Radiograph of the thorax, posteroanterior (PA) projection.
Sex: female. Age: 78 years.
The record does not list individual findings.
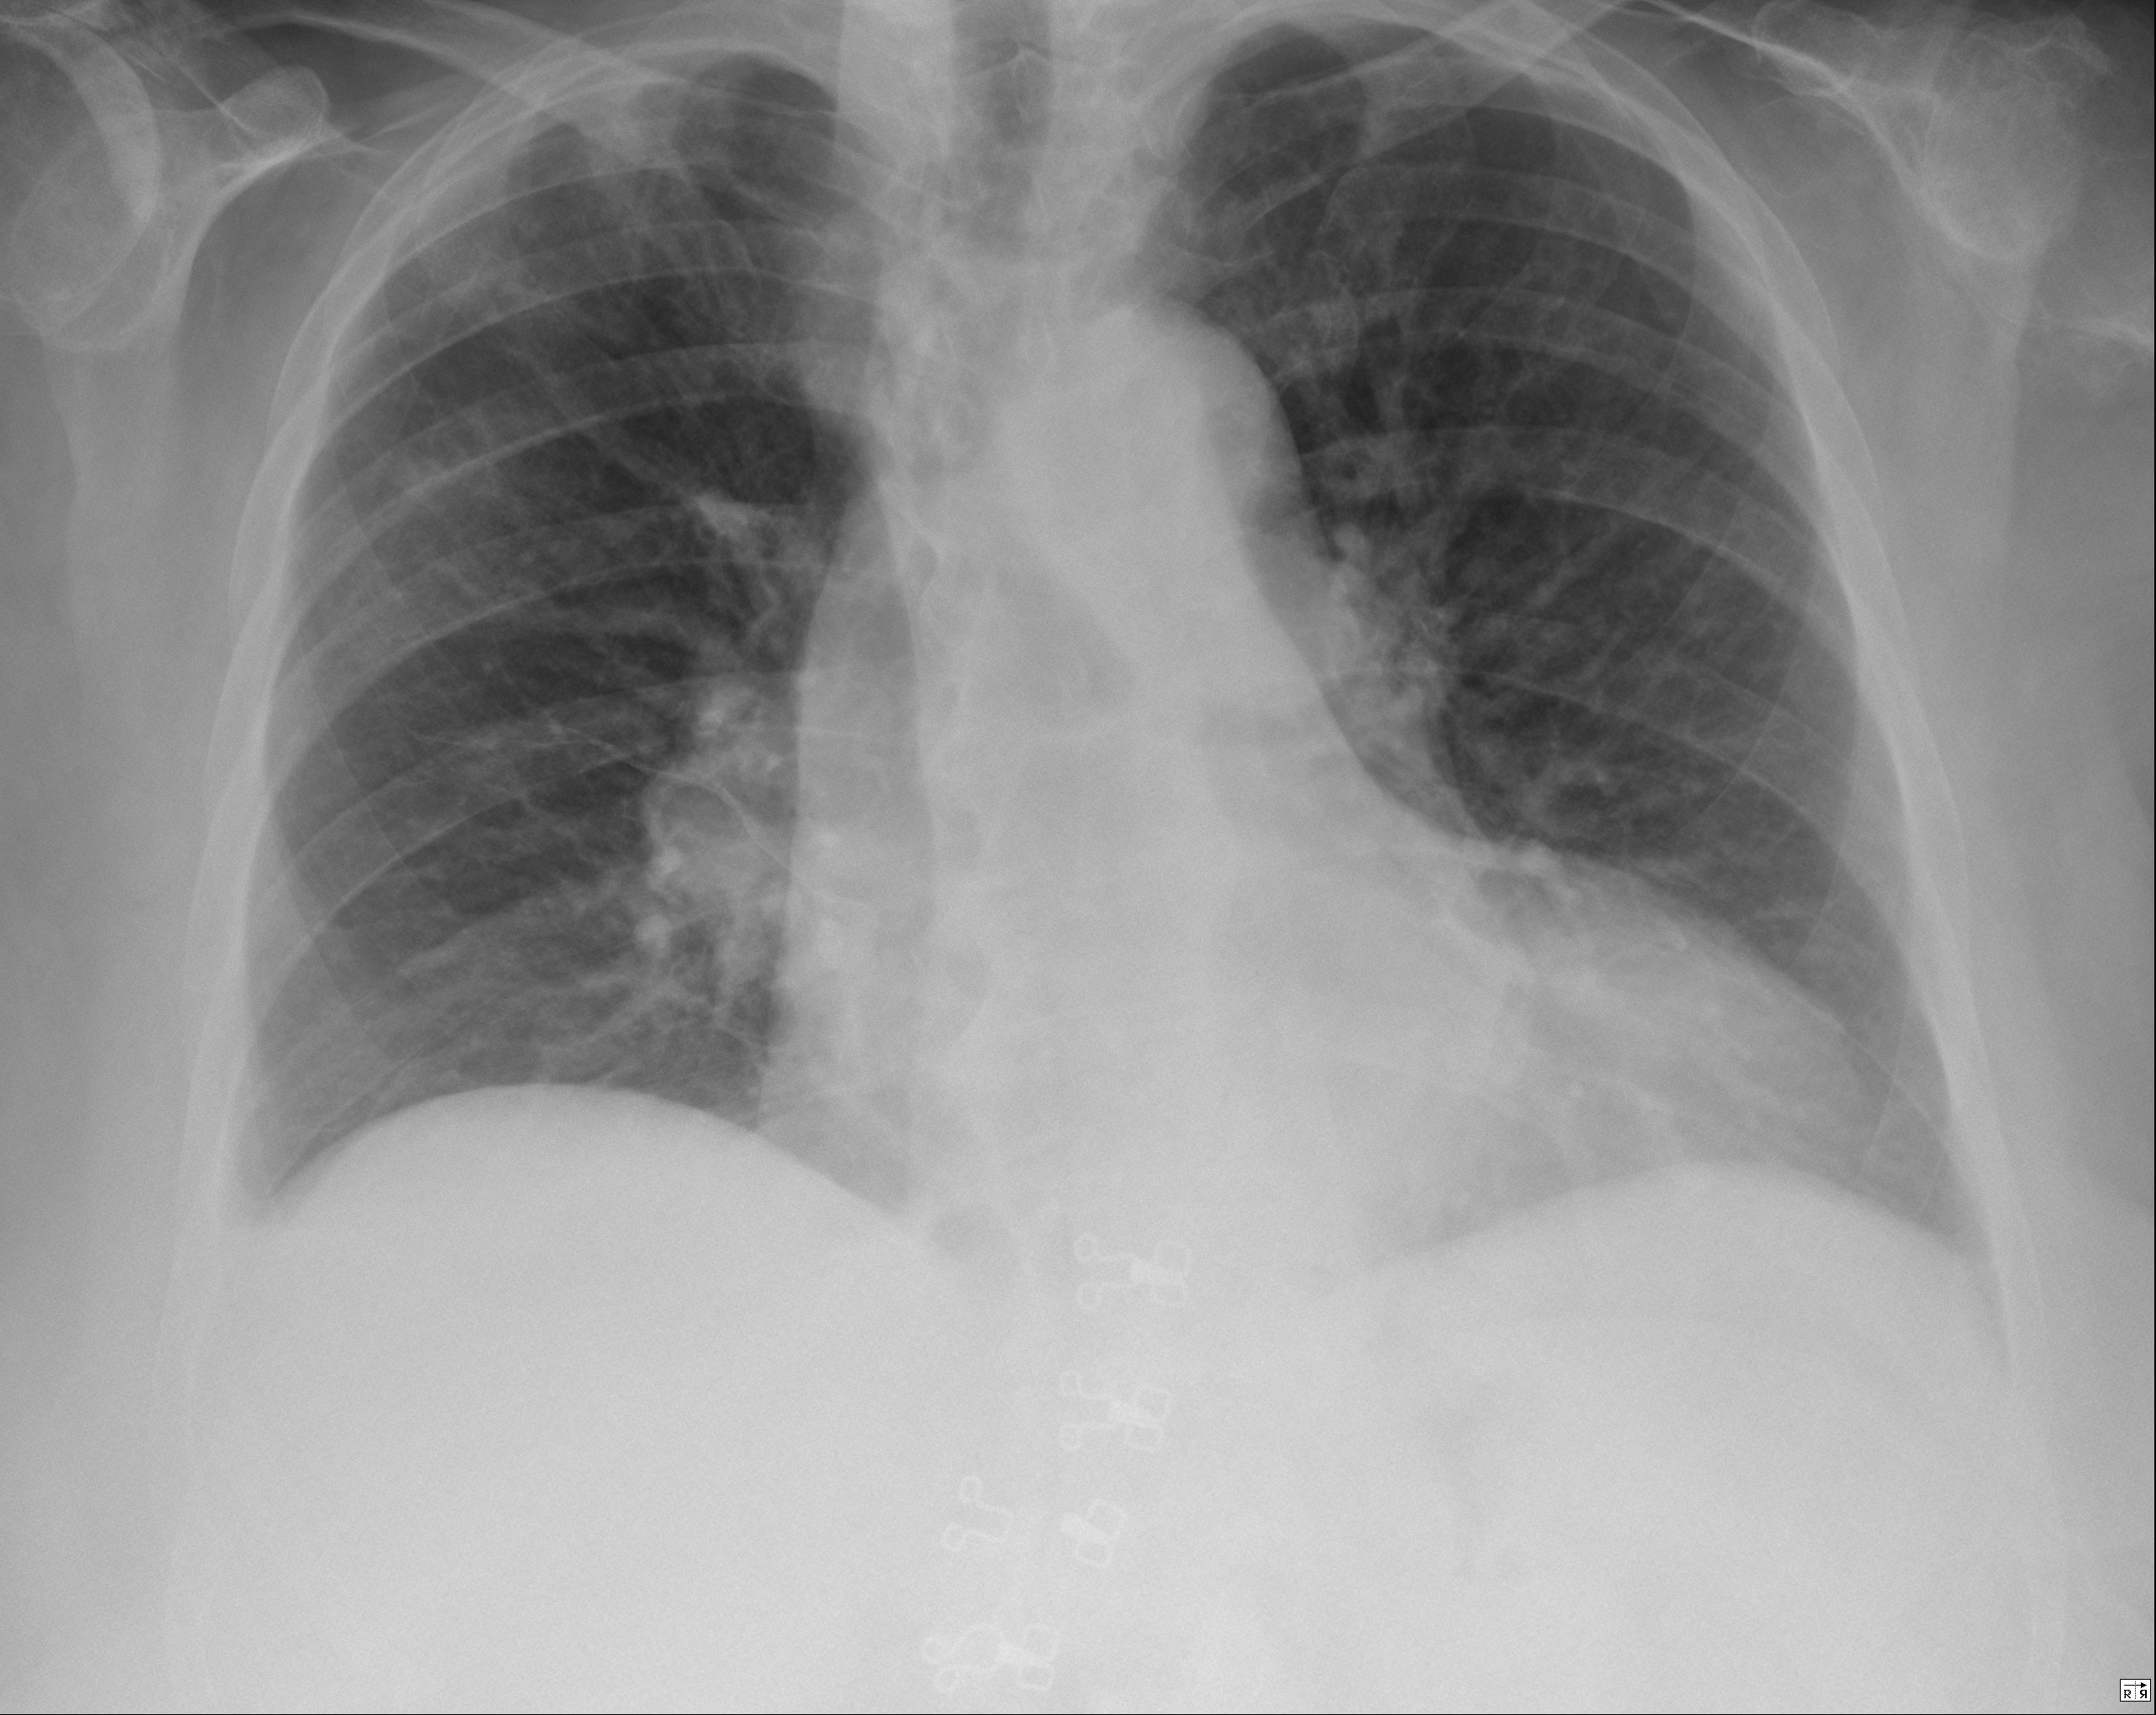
The patient tested positive for COVID-19 on a nasopharyngeal swab.